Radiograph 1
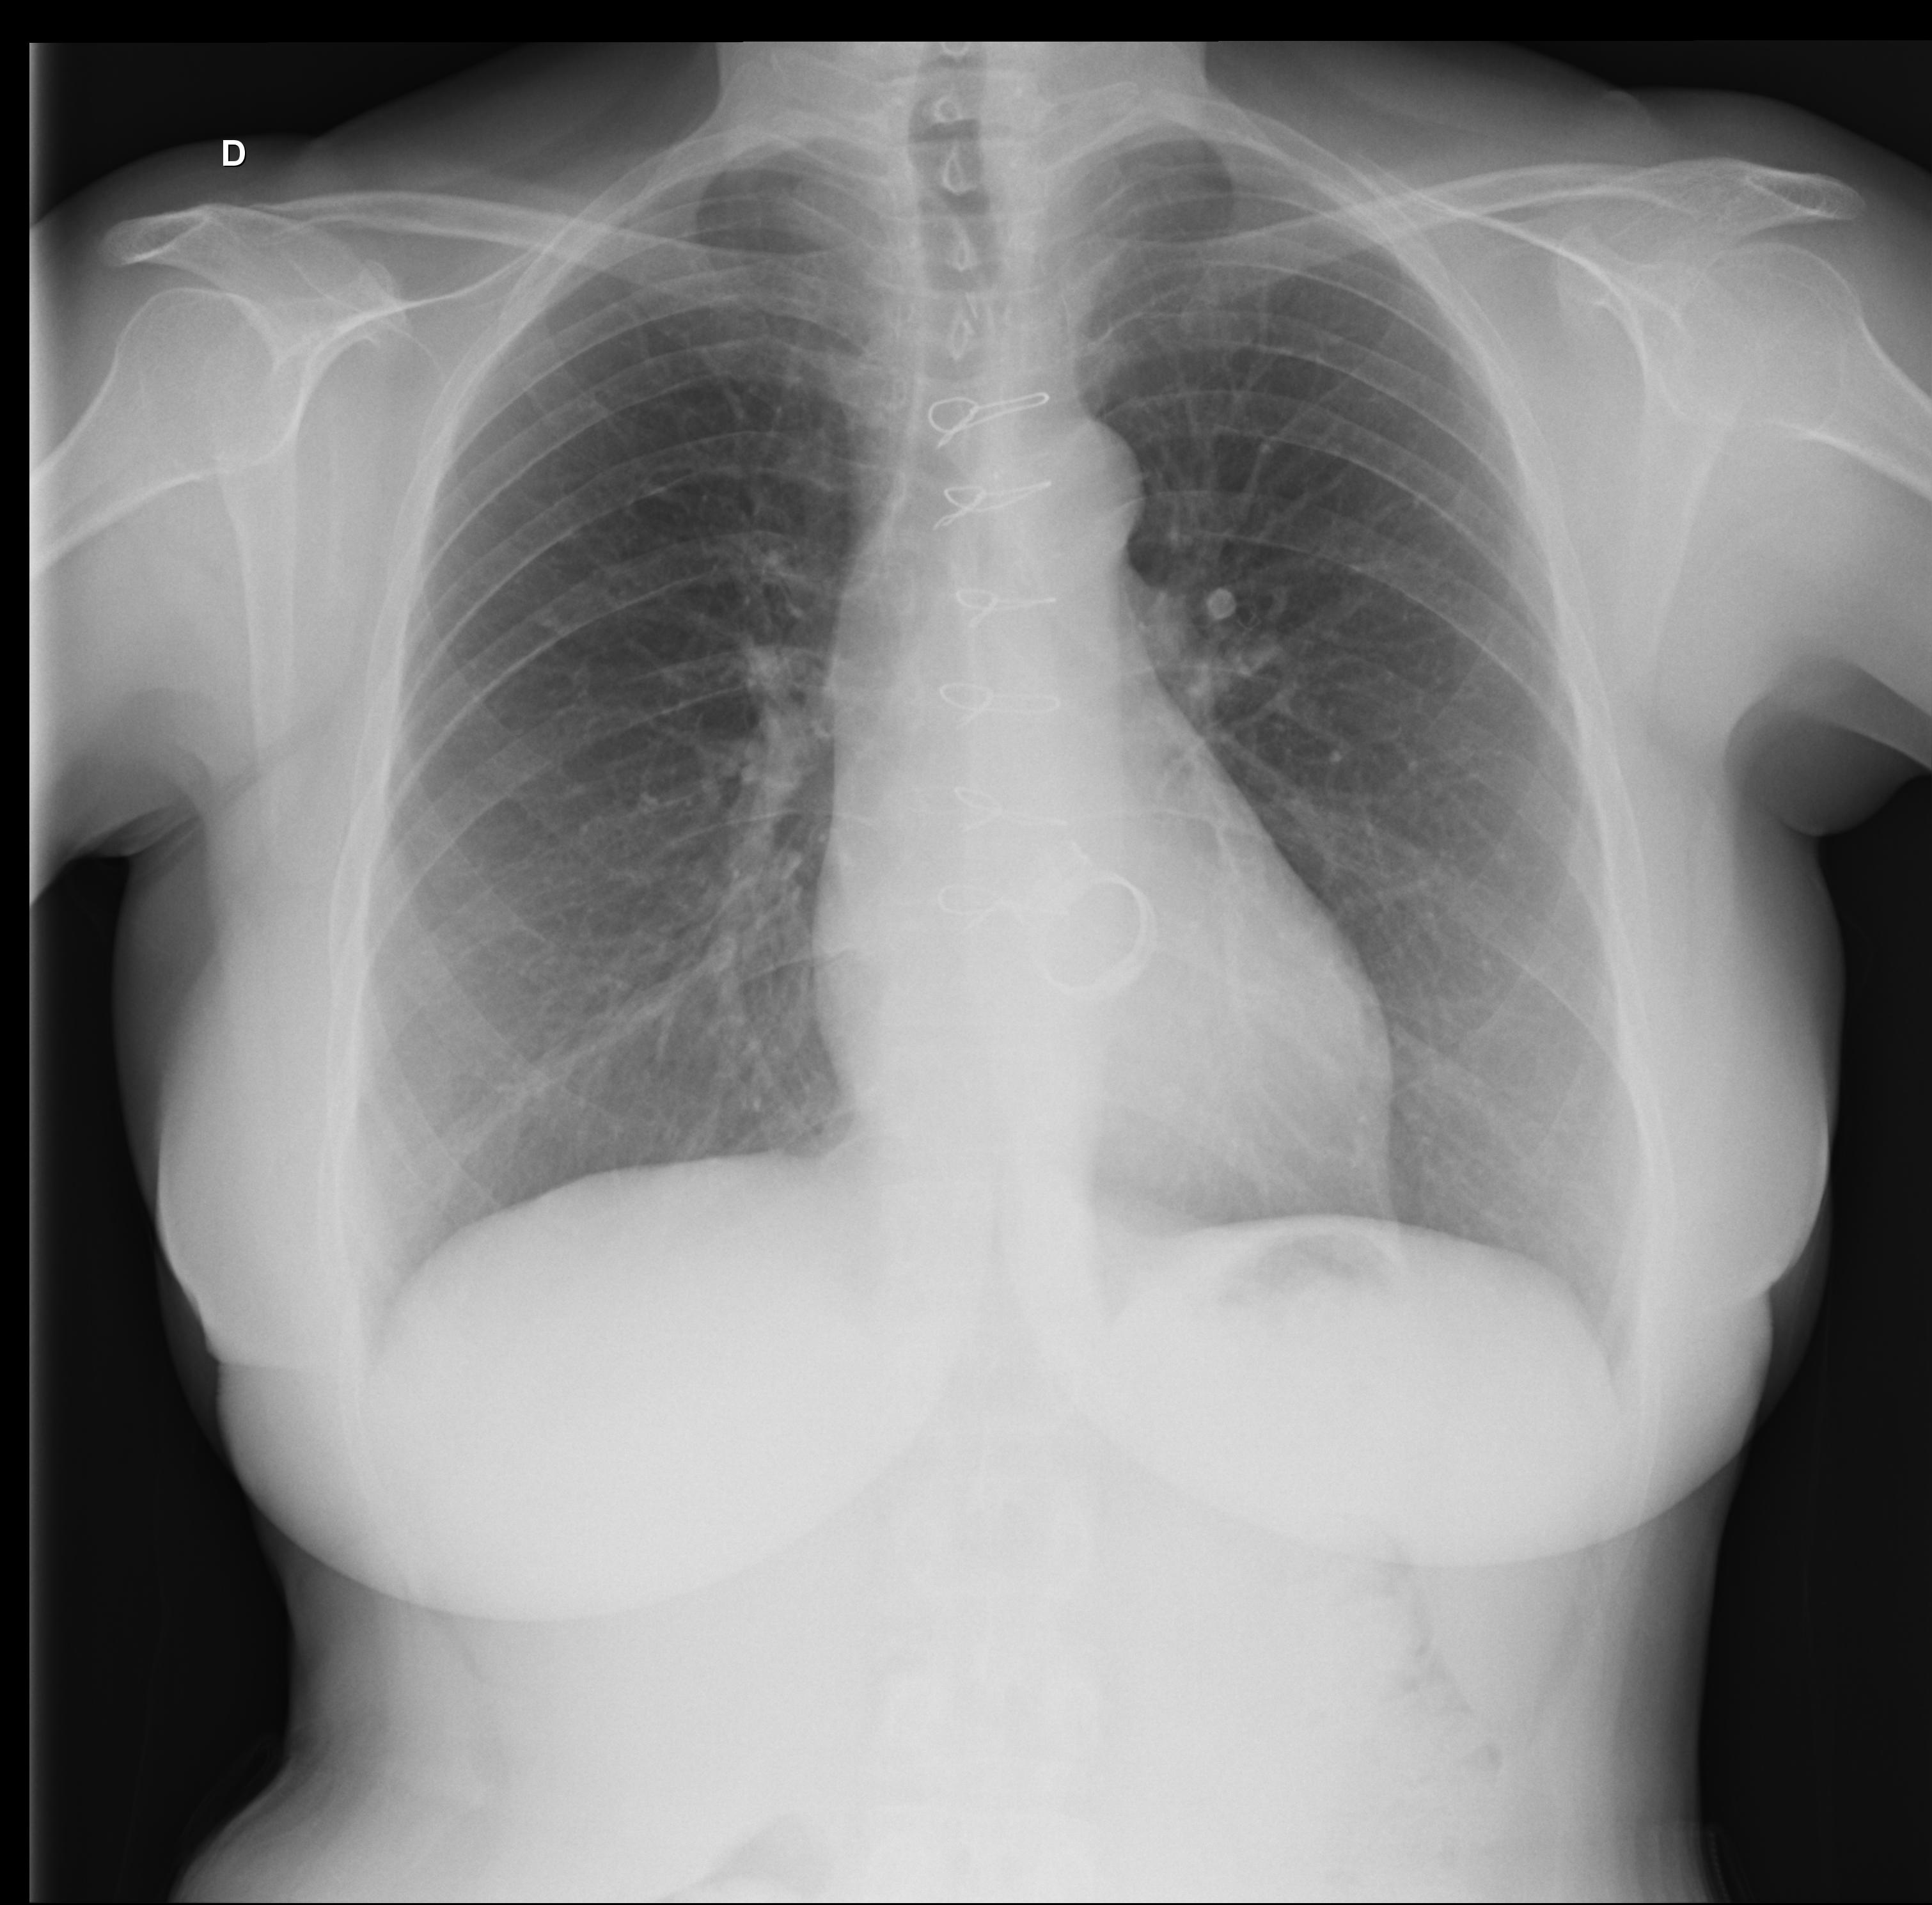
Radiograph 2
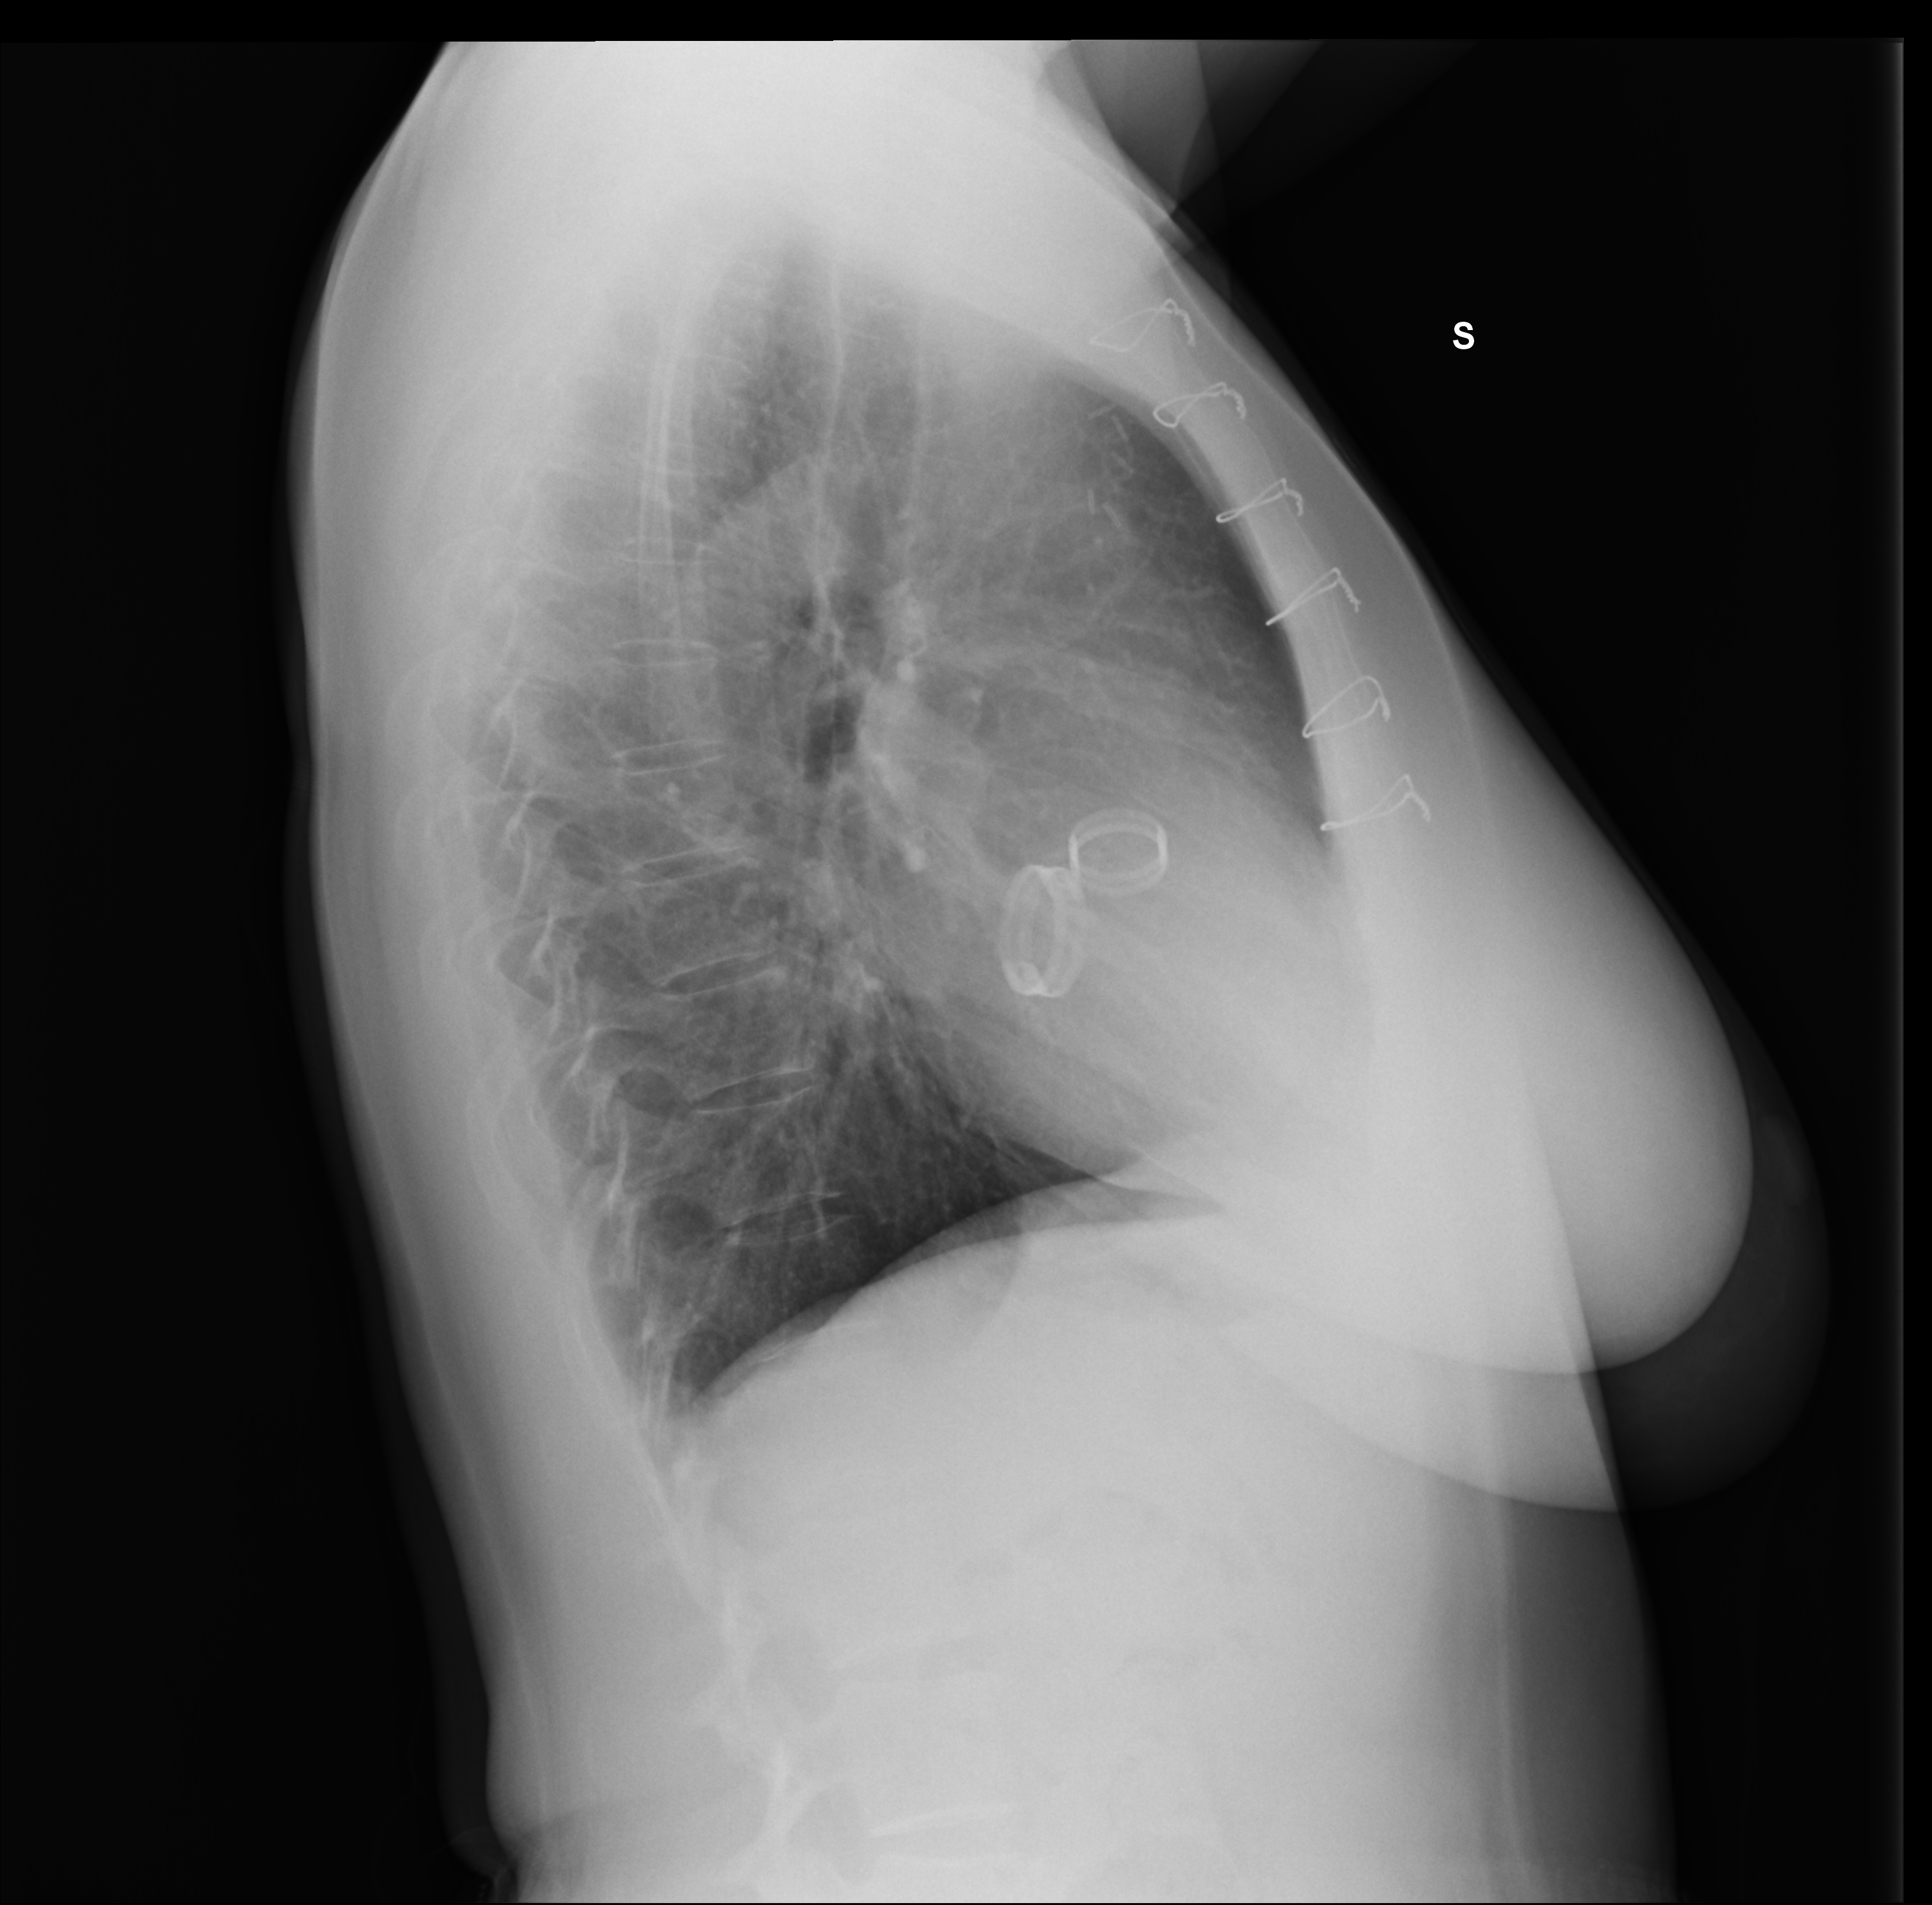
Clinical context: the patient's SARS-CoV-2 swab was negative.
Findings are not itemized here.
Examination: chest radiography. Views: PA (Radiograph 1), lateral (Radiograph 2).
A radiological abnormality was recorded.